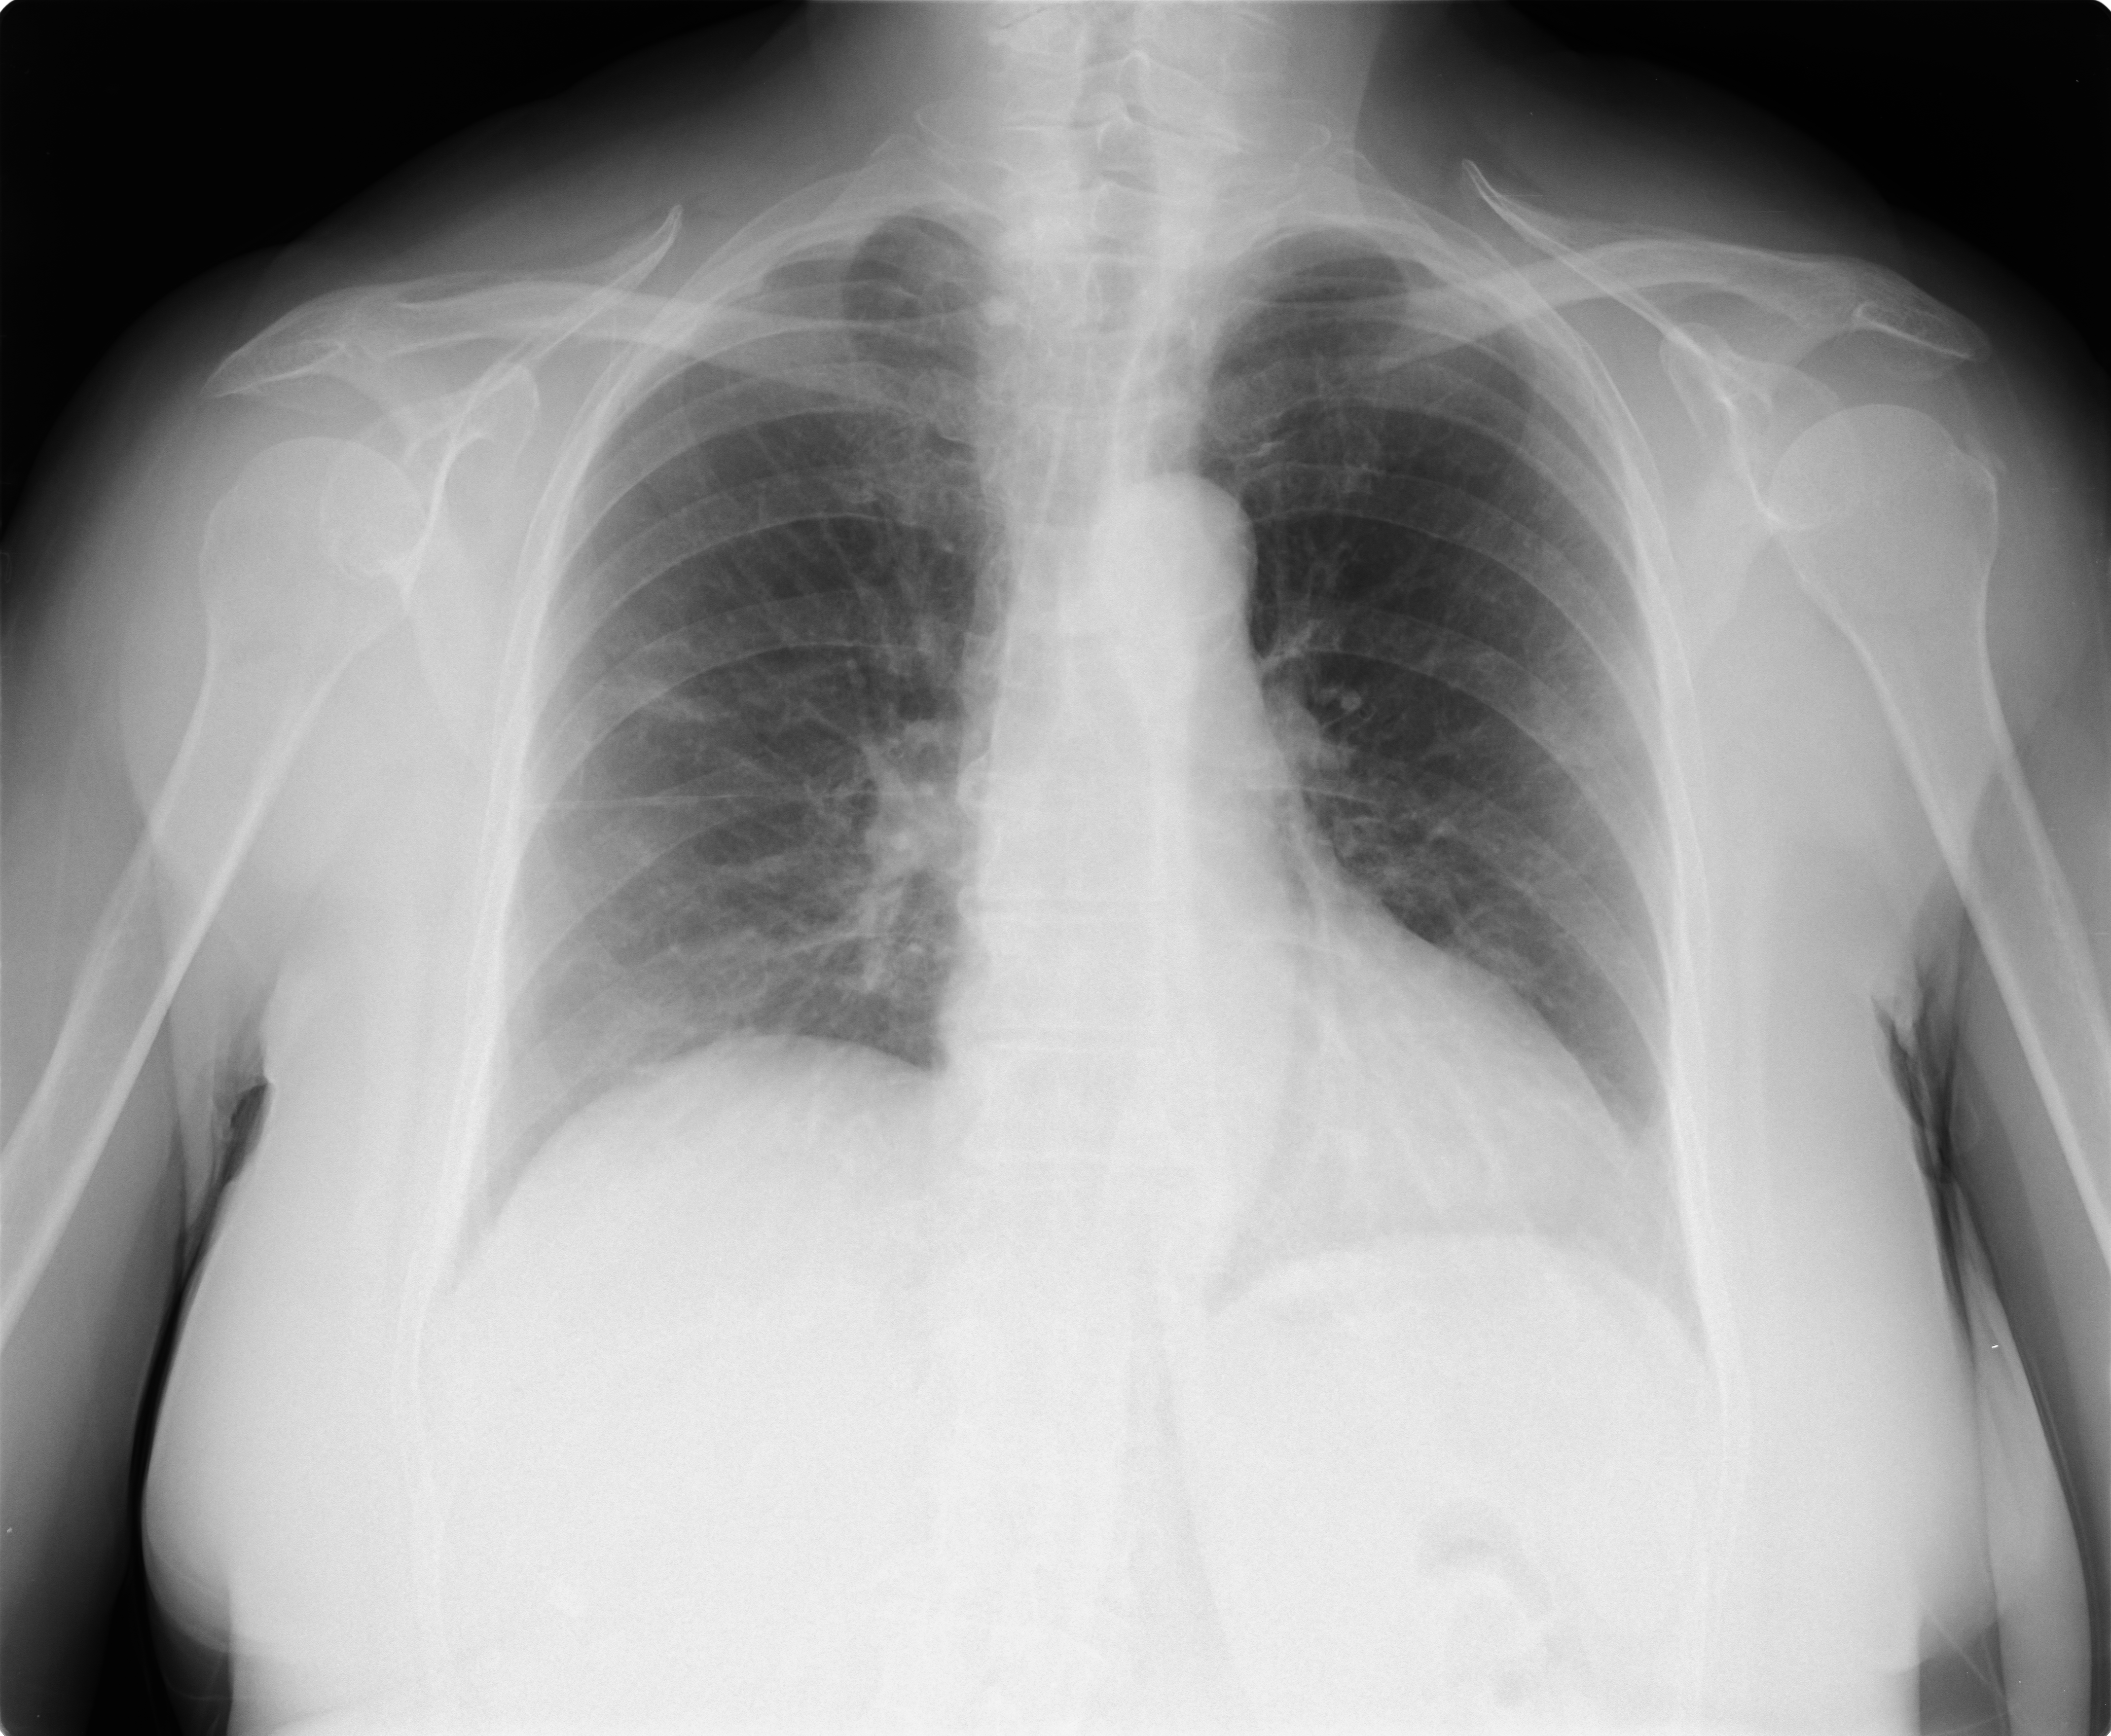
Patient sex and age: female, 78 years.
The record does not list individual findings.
This is a radiograph of the chest.
The examination was labelled abnormal by radiologists.
Laboratory testing of a nasopharyngeal swab was positive for SARS-CoV-2.